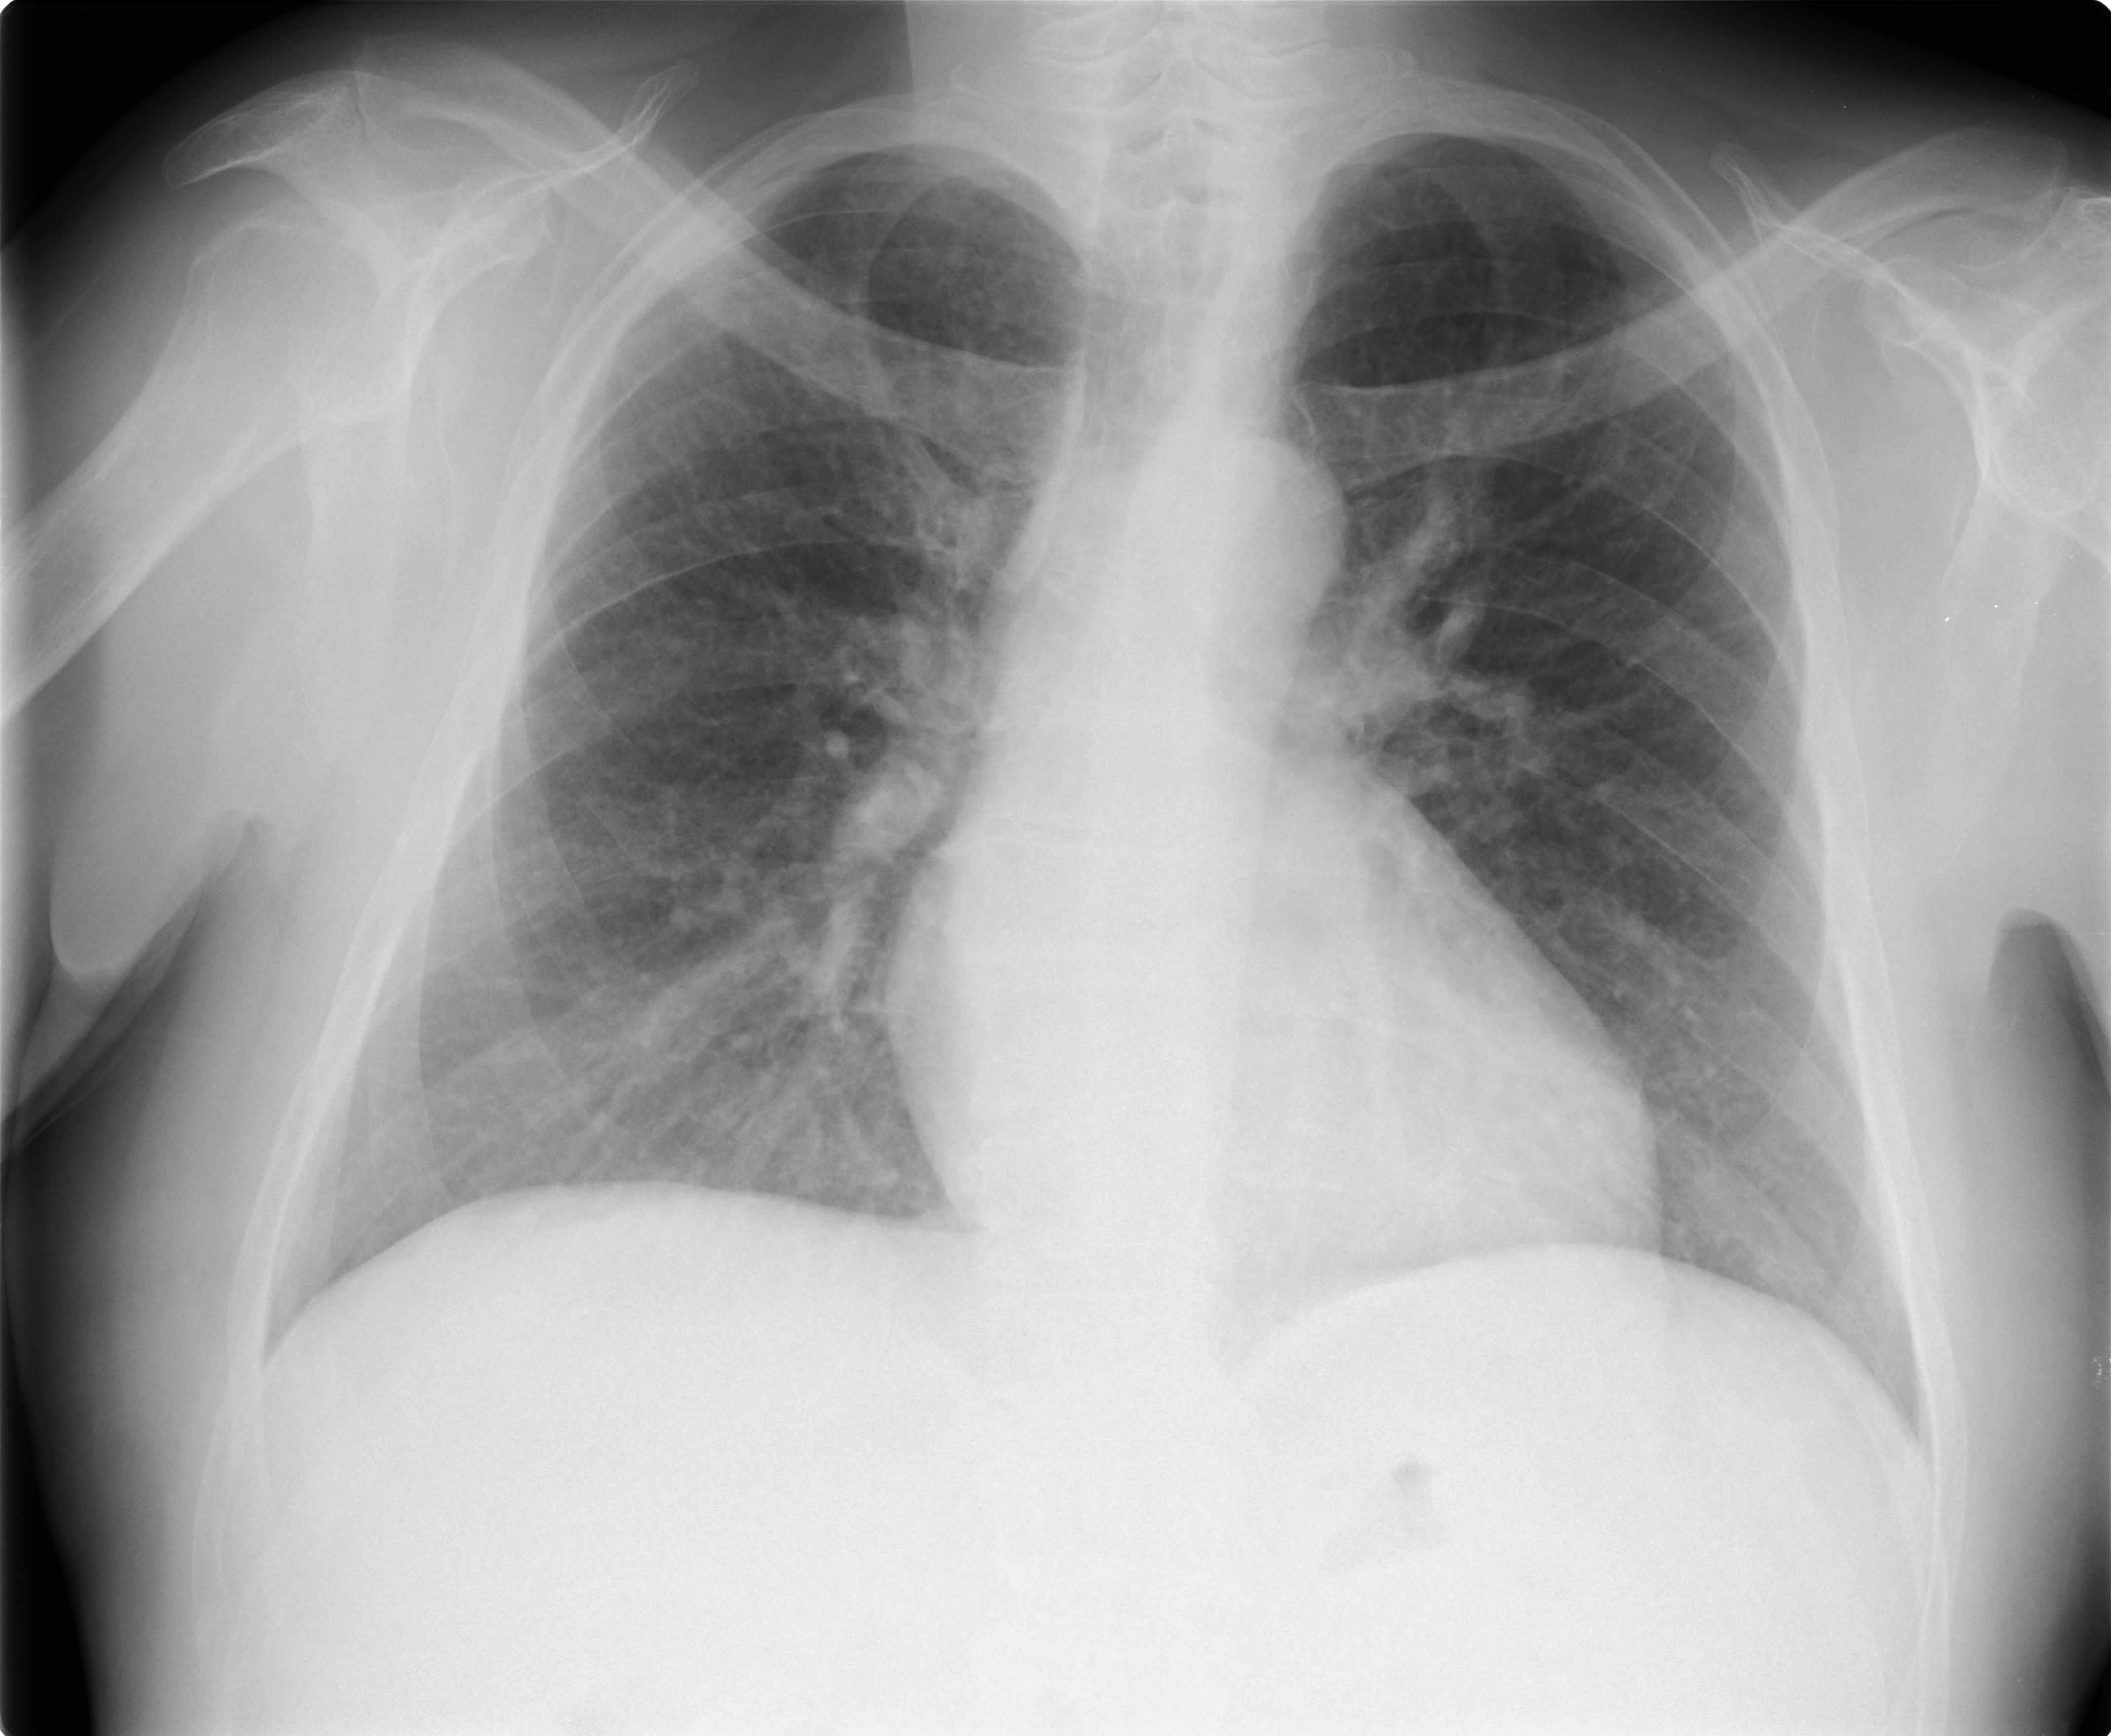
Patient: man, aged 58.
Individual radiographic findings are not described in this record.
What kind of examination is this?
Radiograph of the thorax.
The patient tested negative for COVID-19 on a nasopharyngeal swab.
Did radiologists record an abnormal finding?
Yes. The examination was labelled abnormal by radiologists.